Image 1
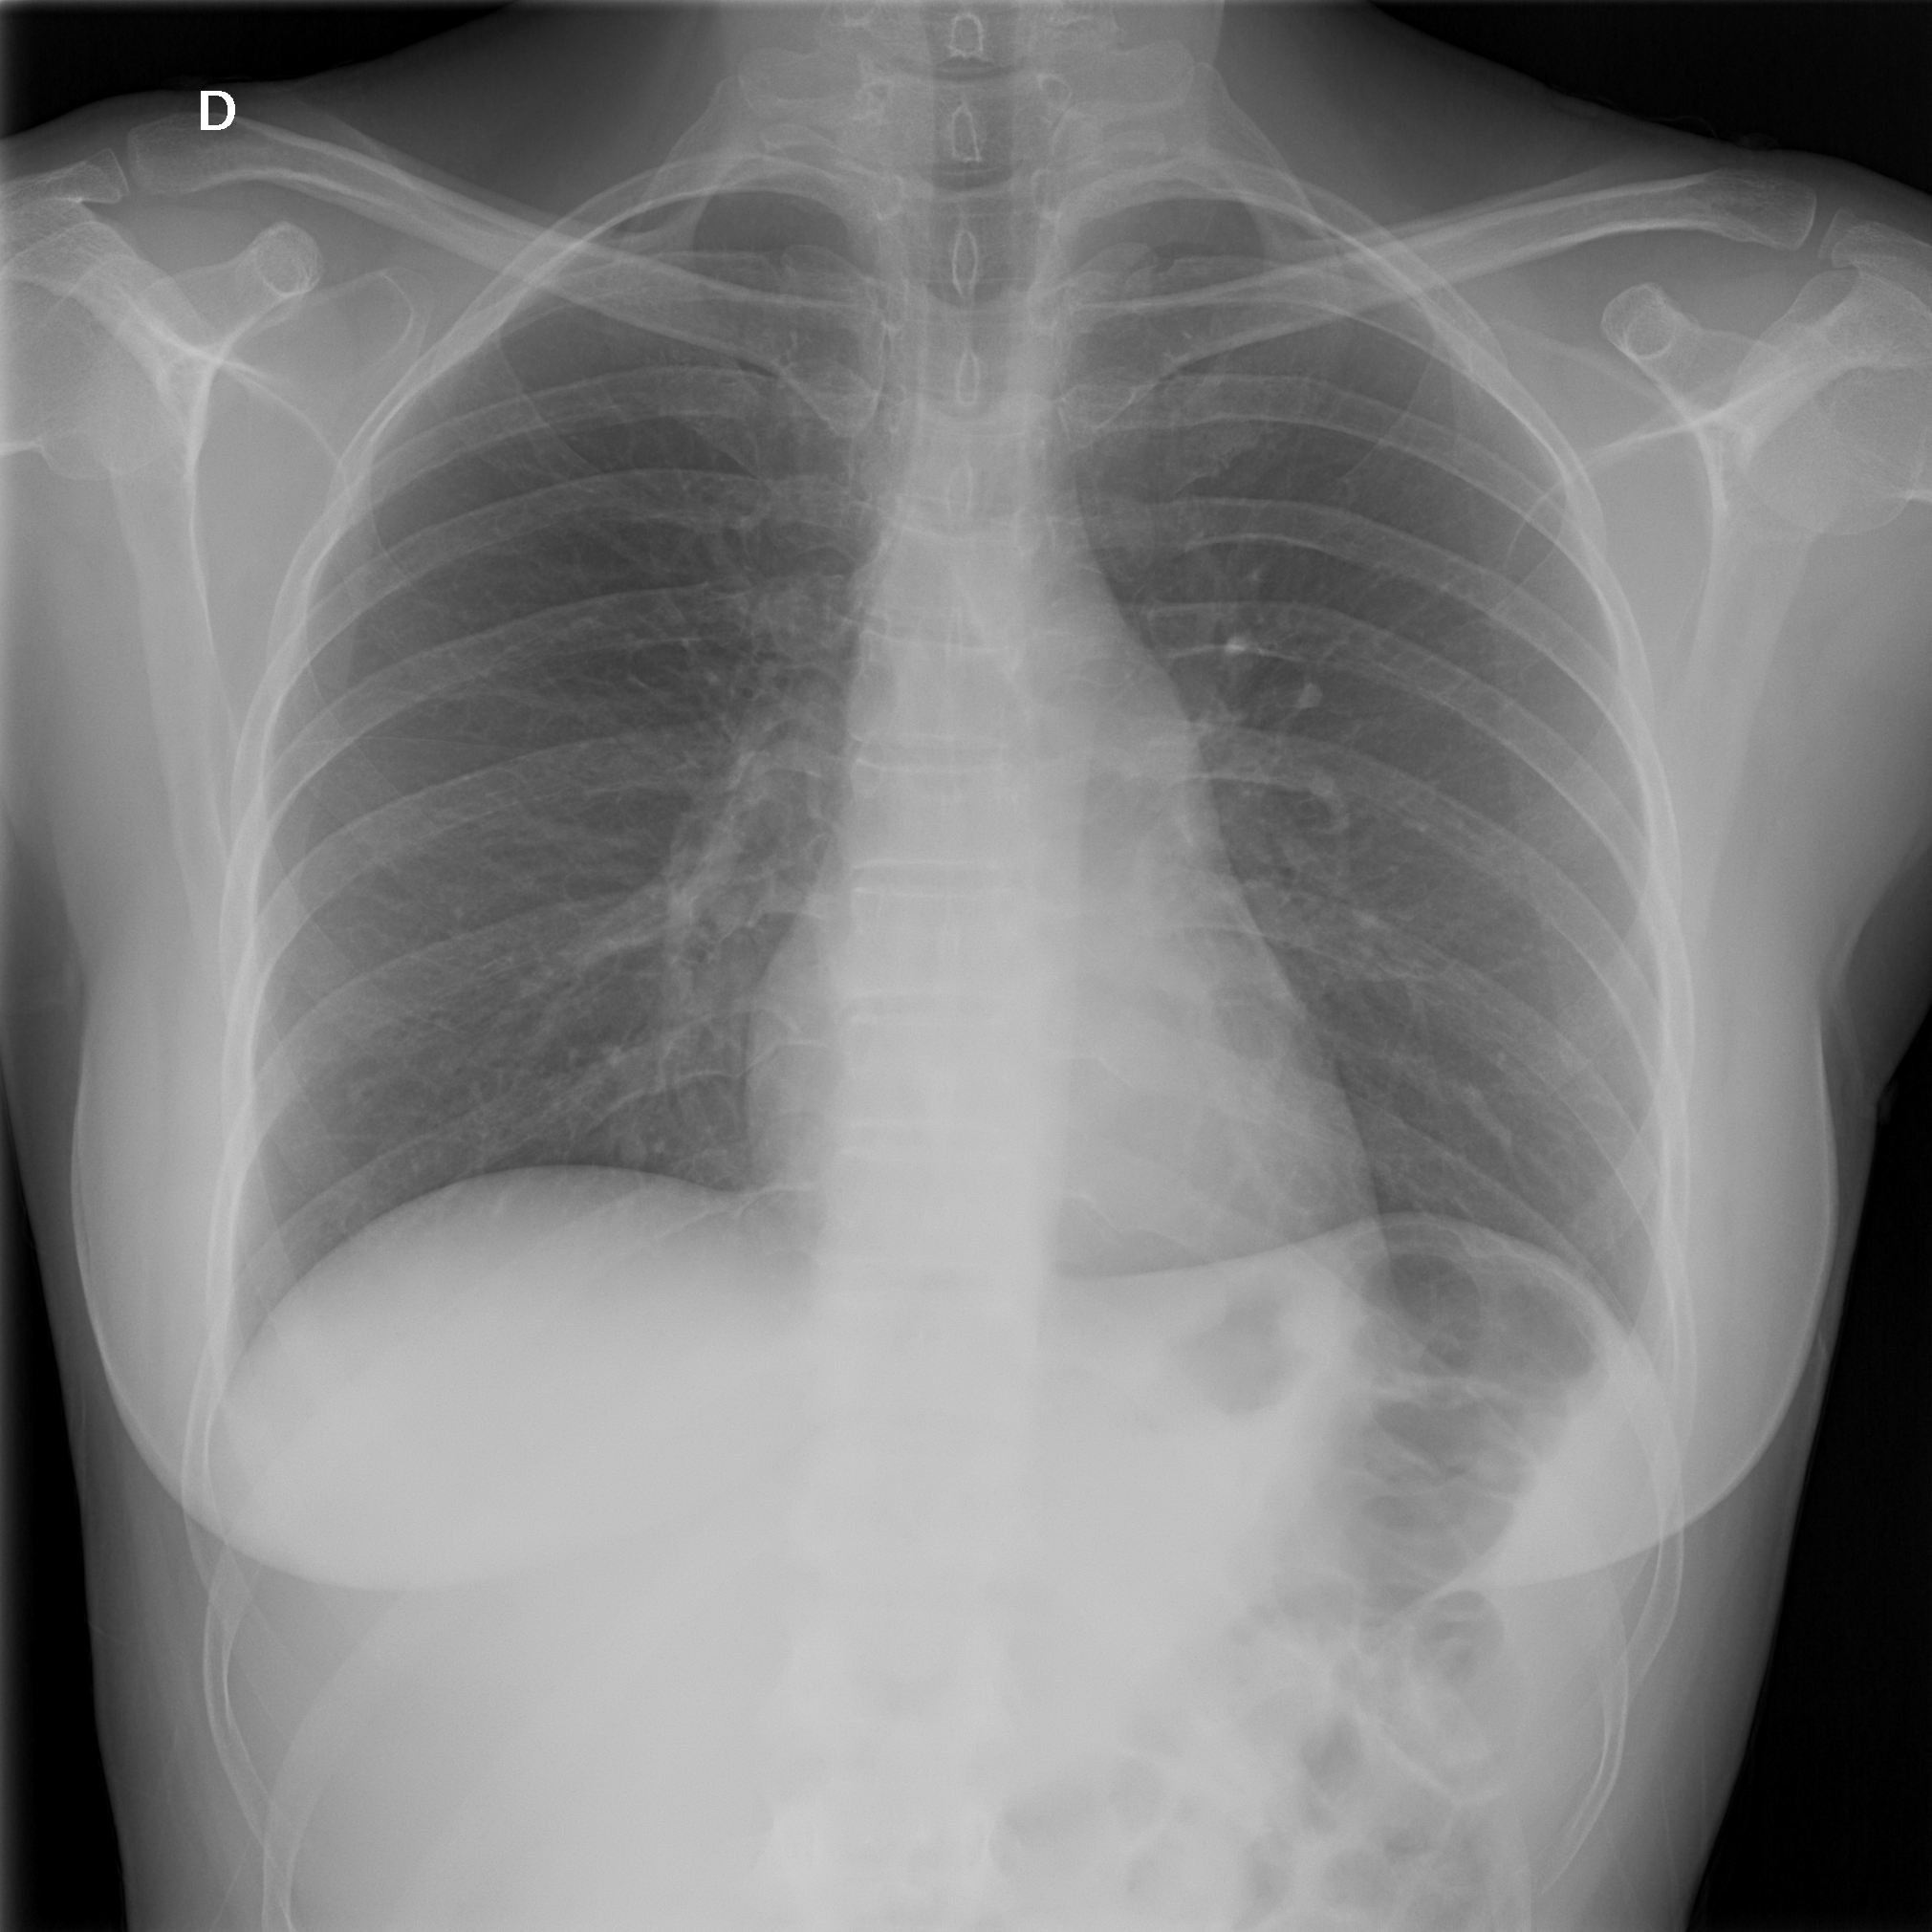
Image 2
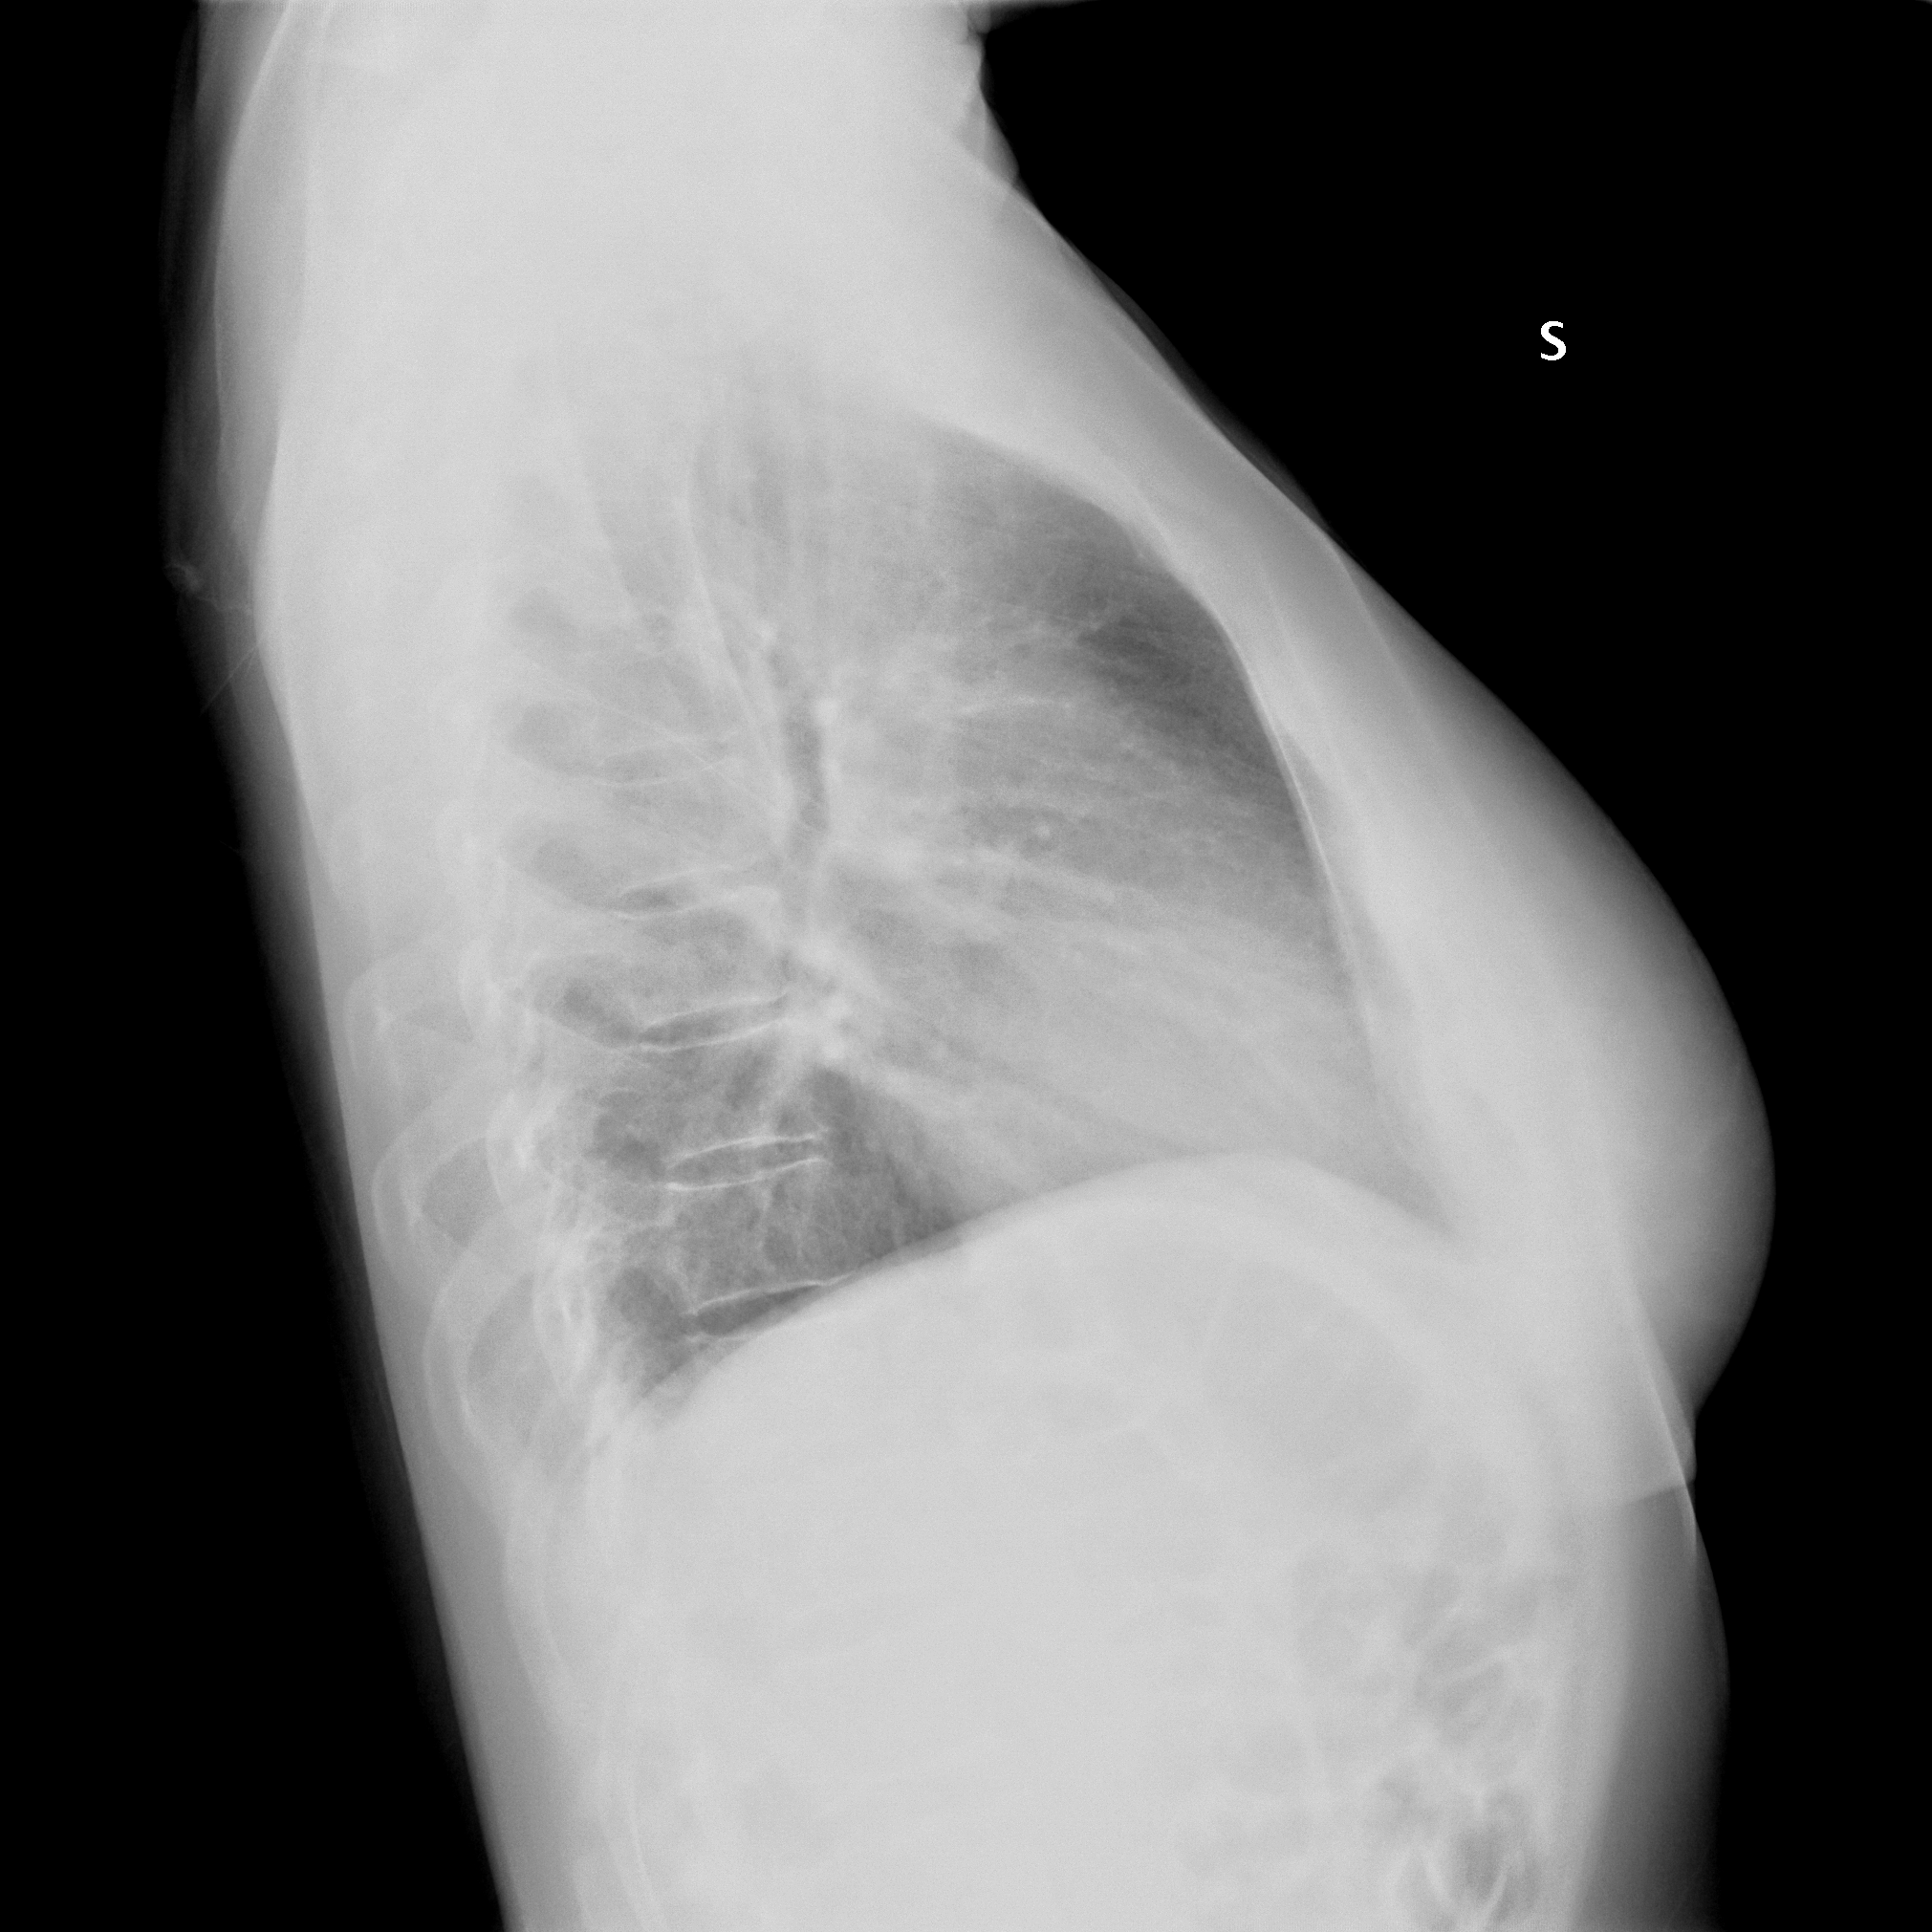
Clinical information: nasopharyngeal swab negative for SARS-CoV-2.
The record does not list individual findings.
Two chest films of the same patient: PA (Image 1).
The examination was classed as showing no apparent lung pathology.